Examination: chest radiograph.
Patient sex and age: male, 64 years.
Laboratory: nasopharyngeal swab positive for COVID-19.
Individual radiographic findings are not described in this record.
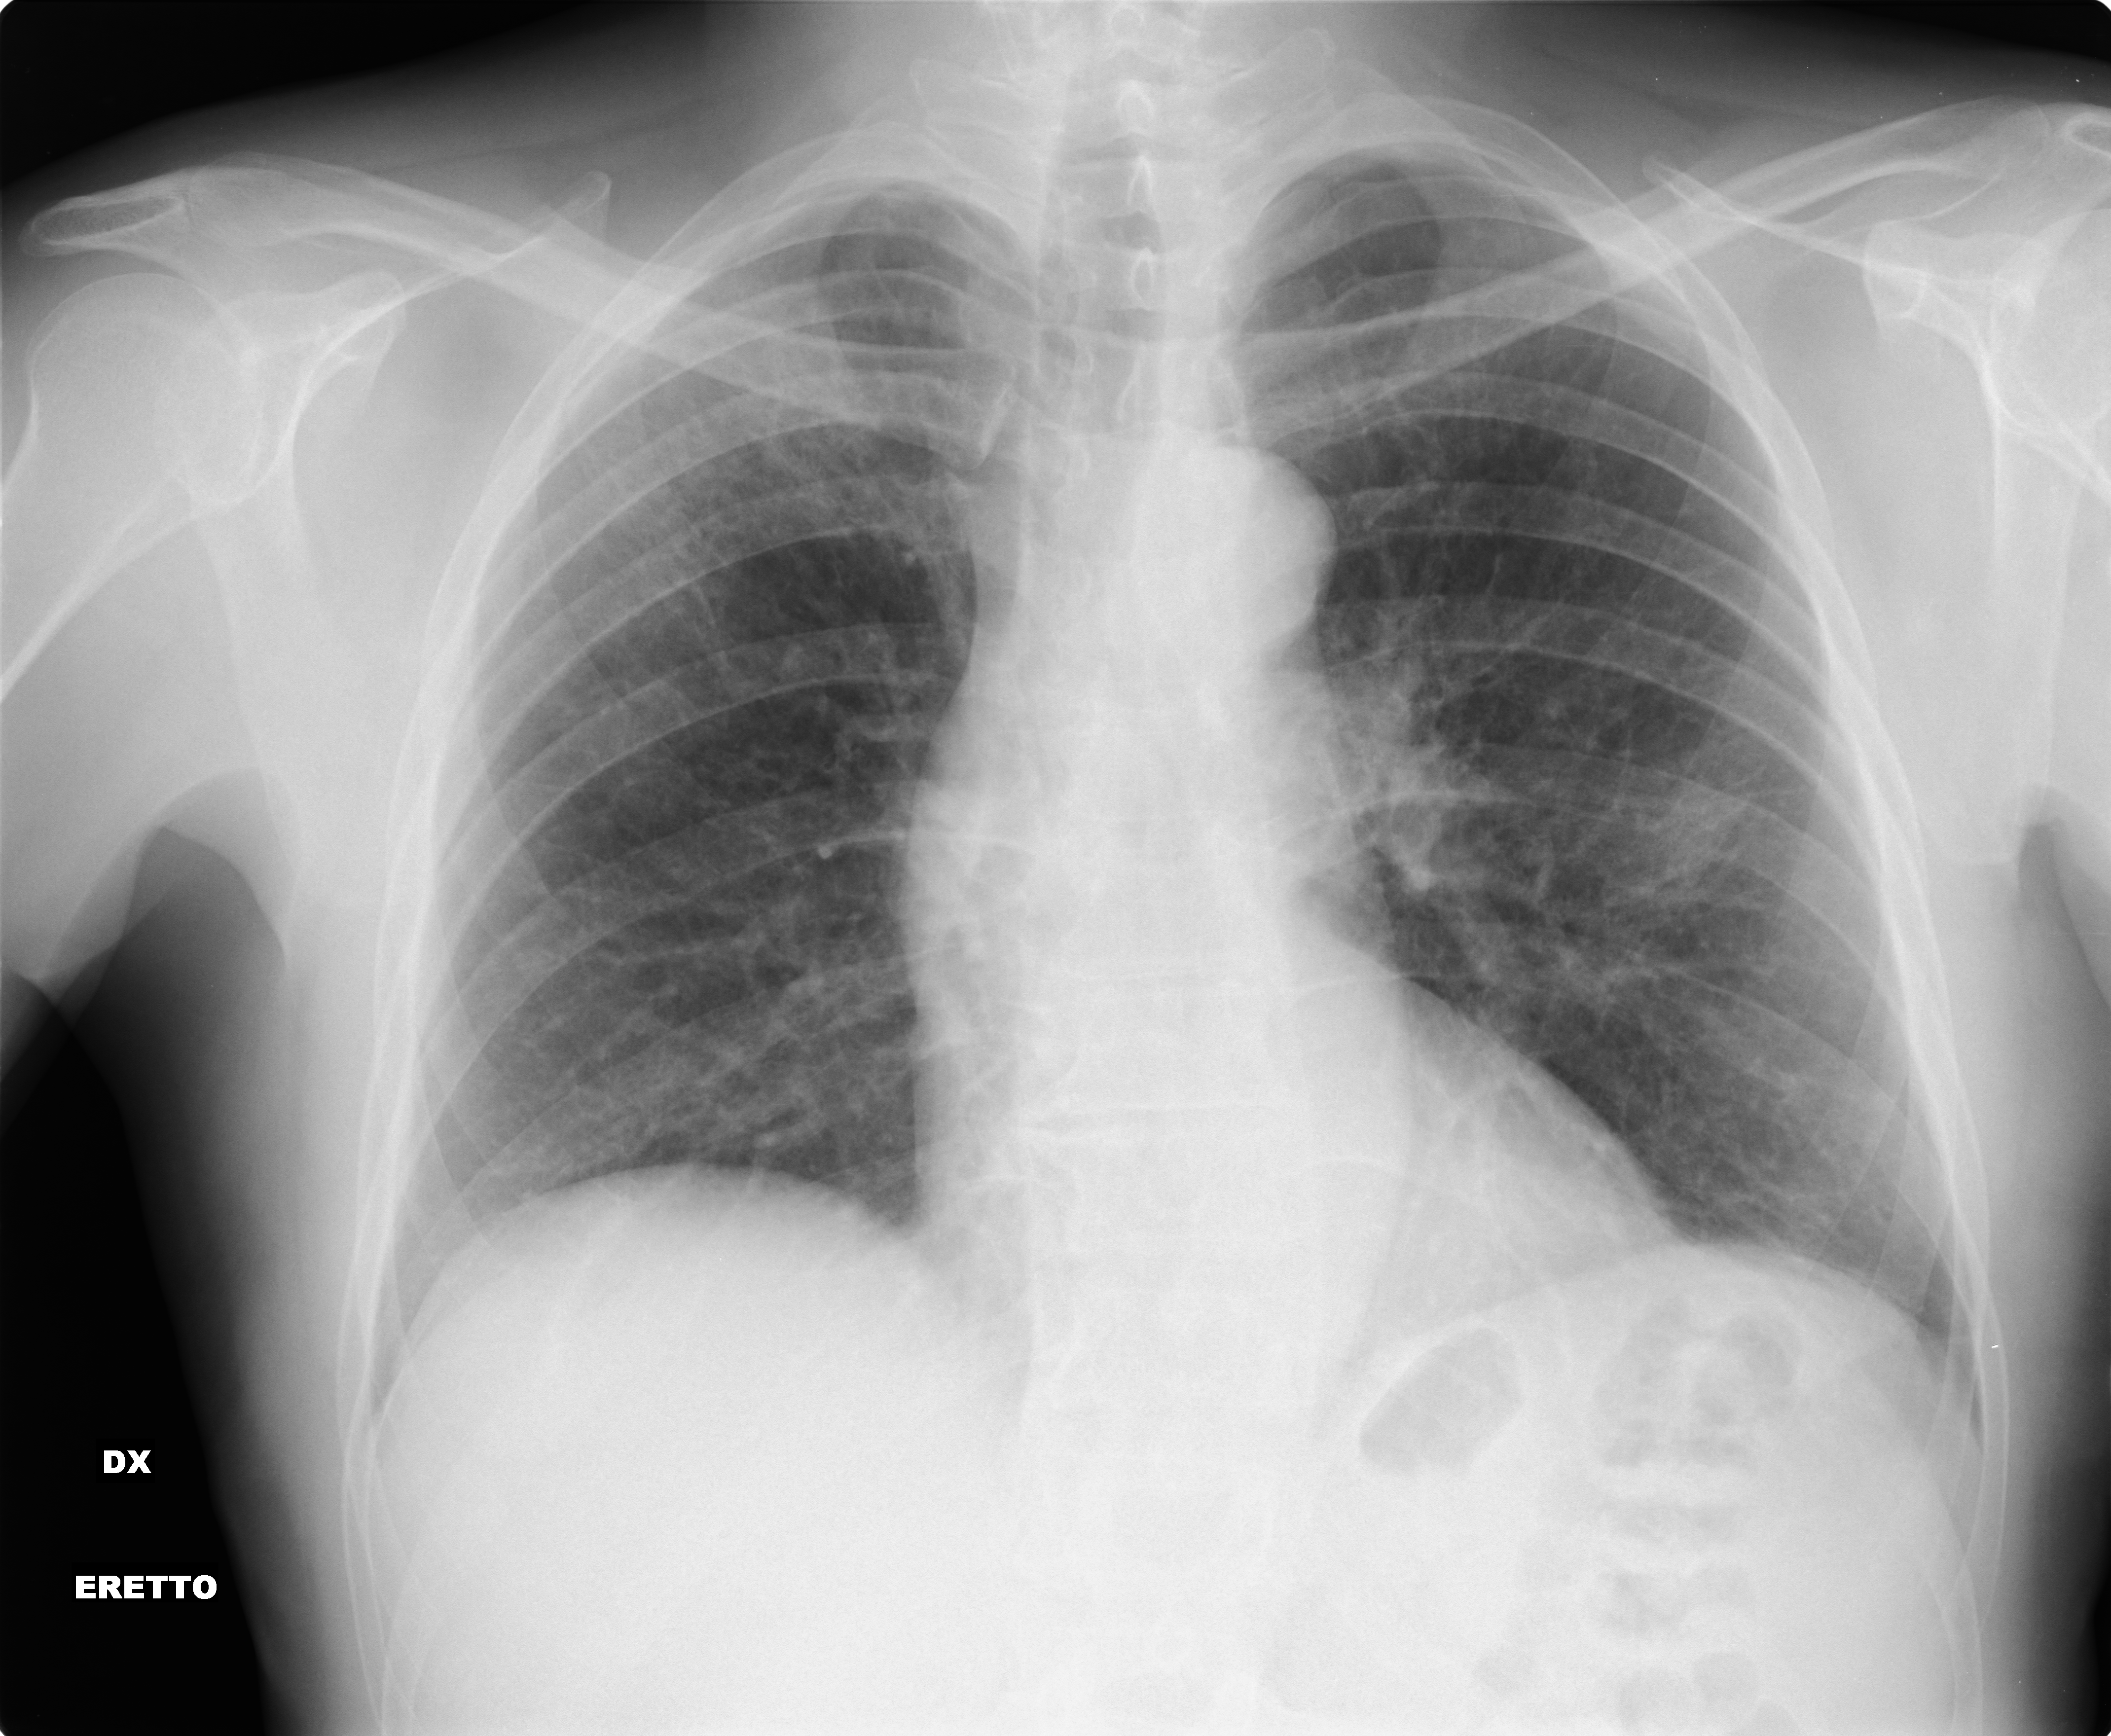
On radiologist review, at least one radiological finding was present.